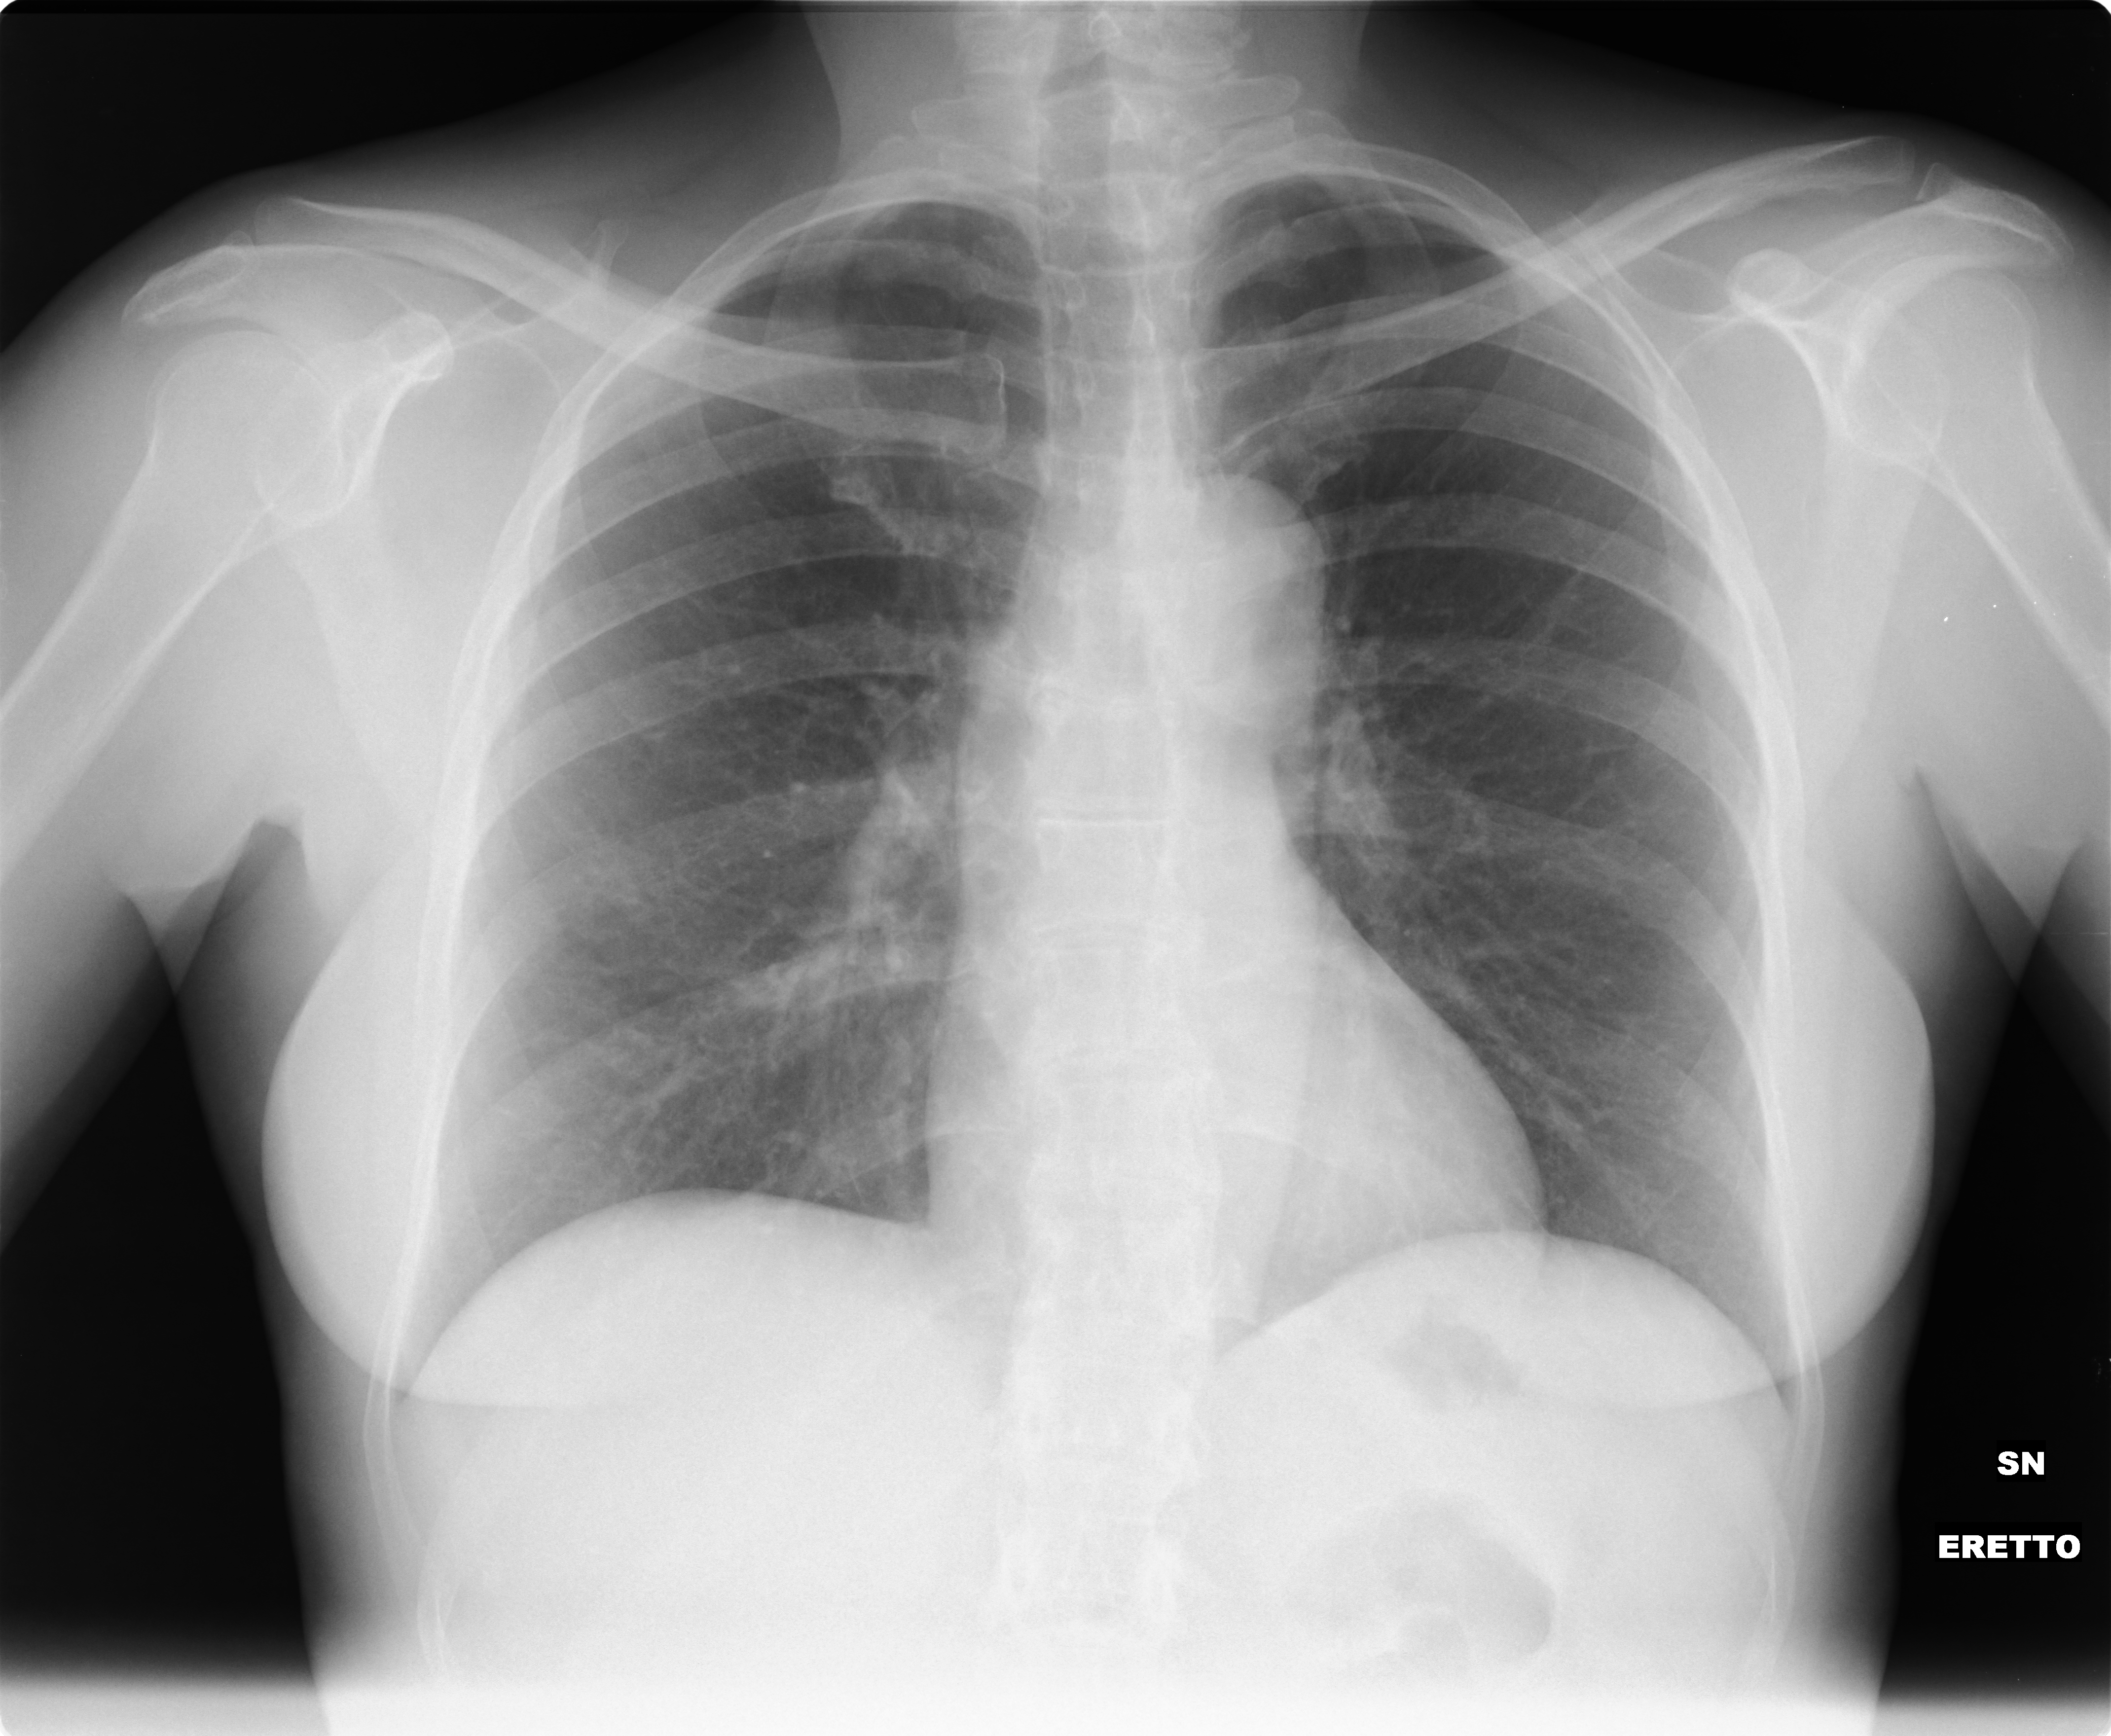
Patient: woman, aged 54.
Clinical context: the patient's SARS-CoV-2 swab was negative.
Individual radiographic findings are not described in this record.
Plain film of the chest.
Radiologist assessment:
No apparent lung finding recorded.